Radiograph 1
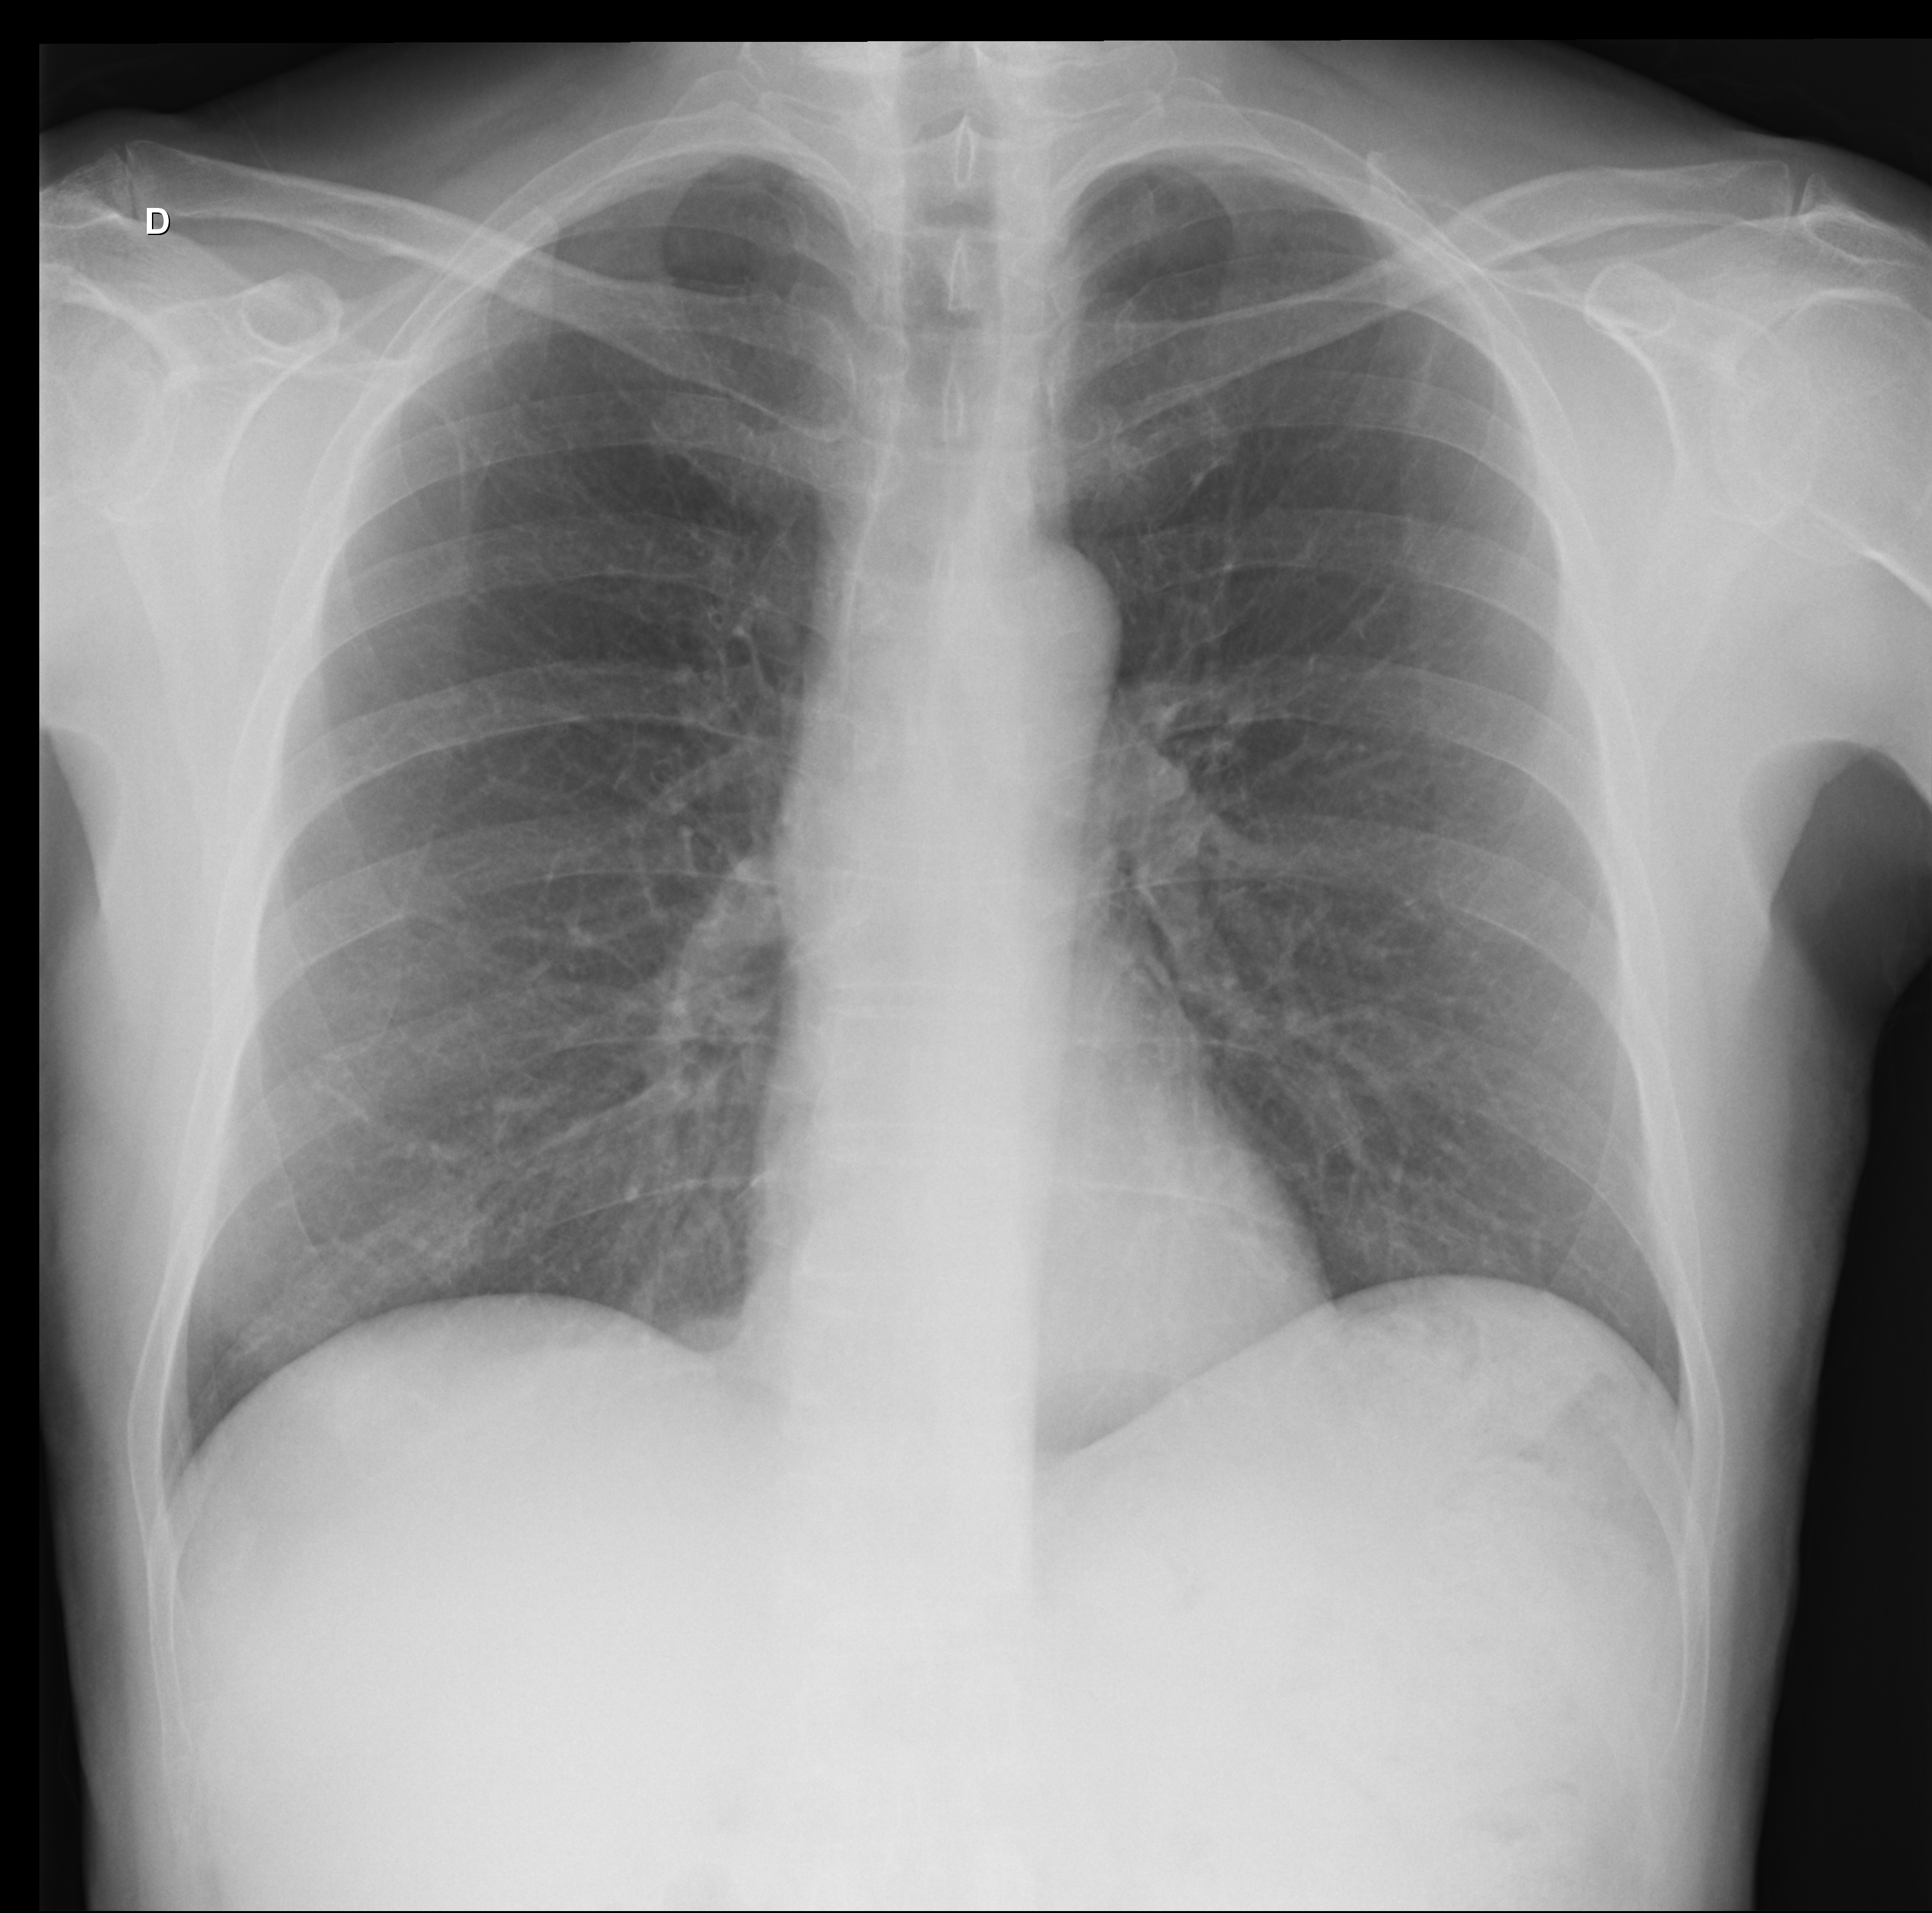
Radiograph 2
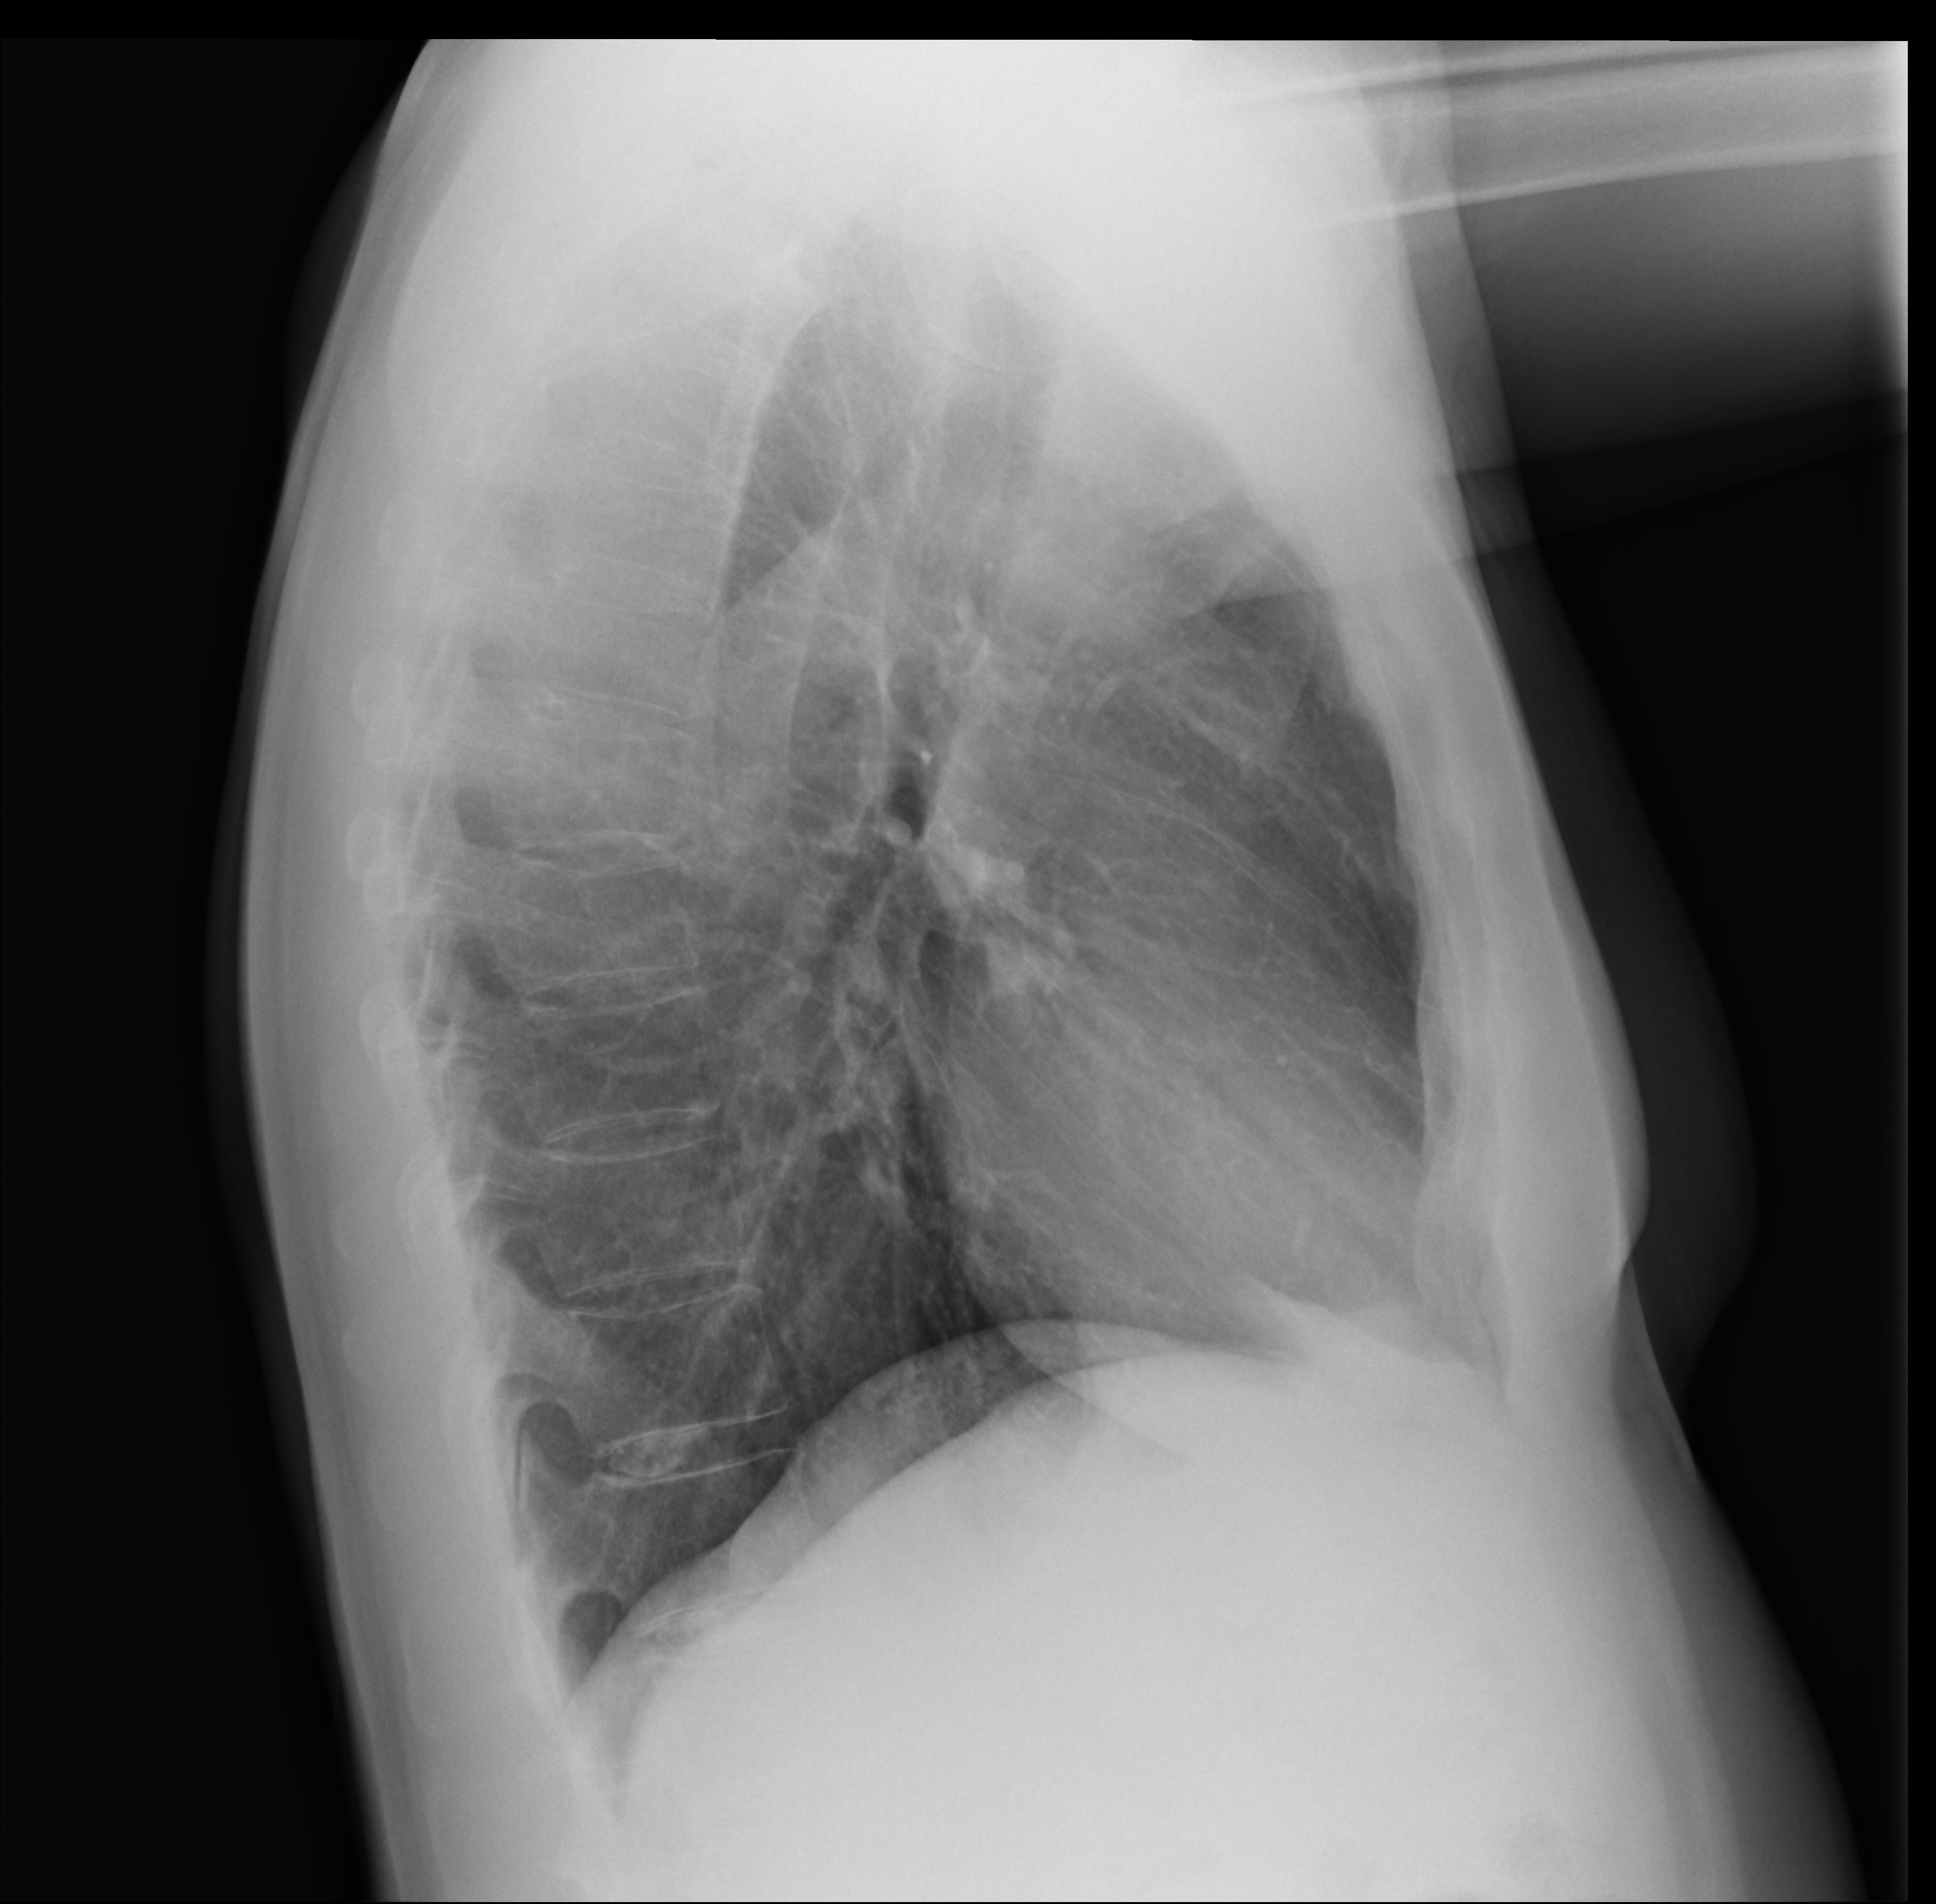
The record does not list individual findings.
Chest radiographs from one examination: PA (Radiograph 1), lateral (Radiograph 2).
LABORATORY (SARS-CoV-2, nasopharyngeal swab):
Negative (virus not detected).
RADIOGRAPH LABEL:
No apparent lung abnormality.